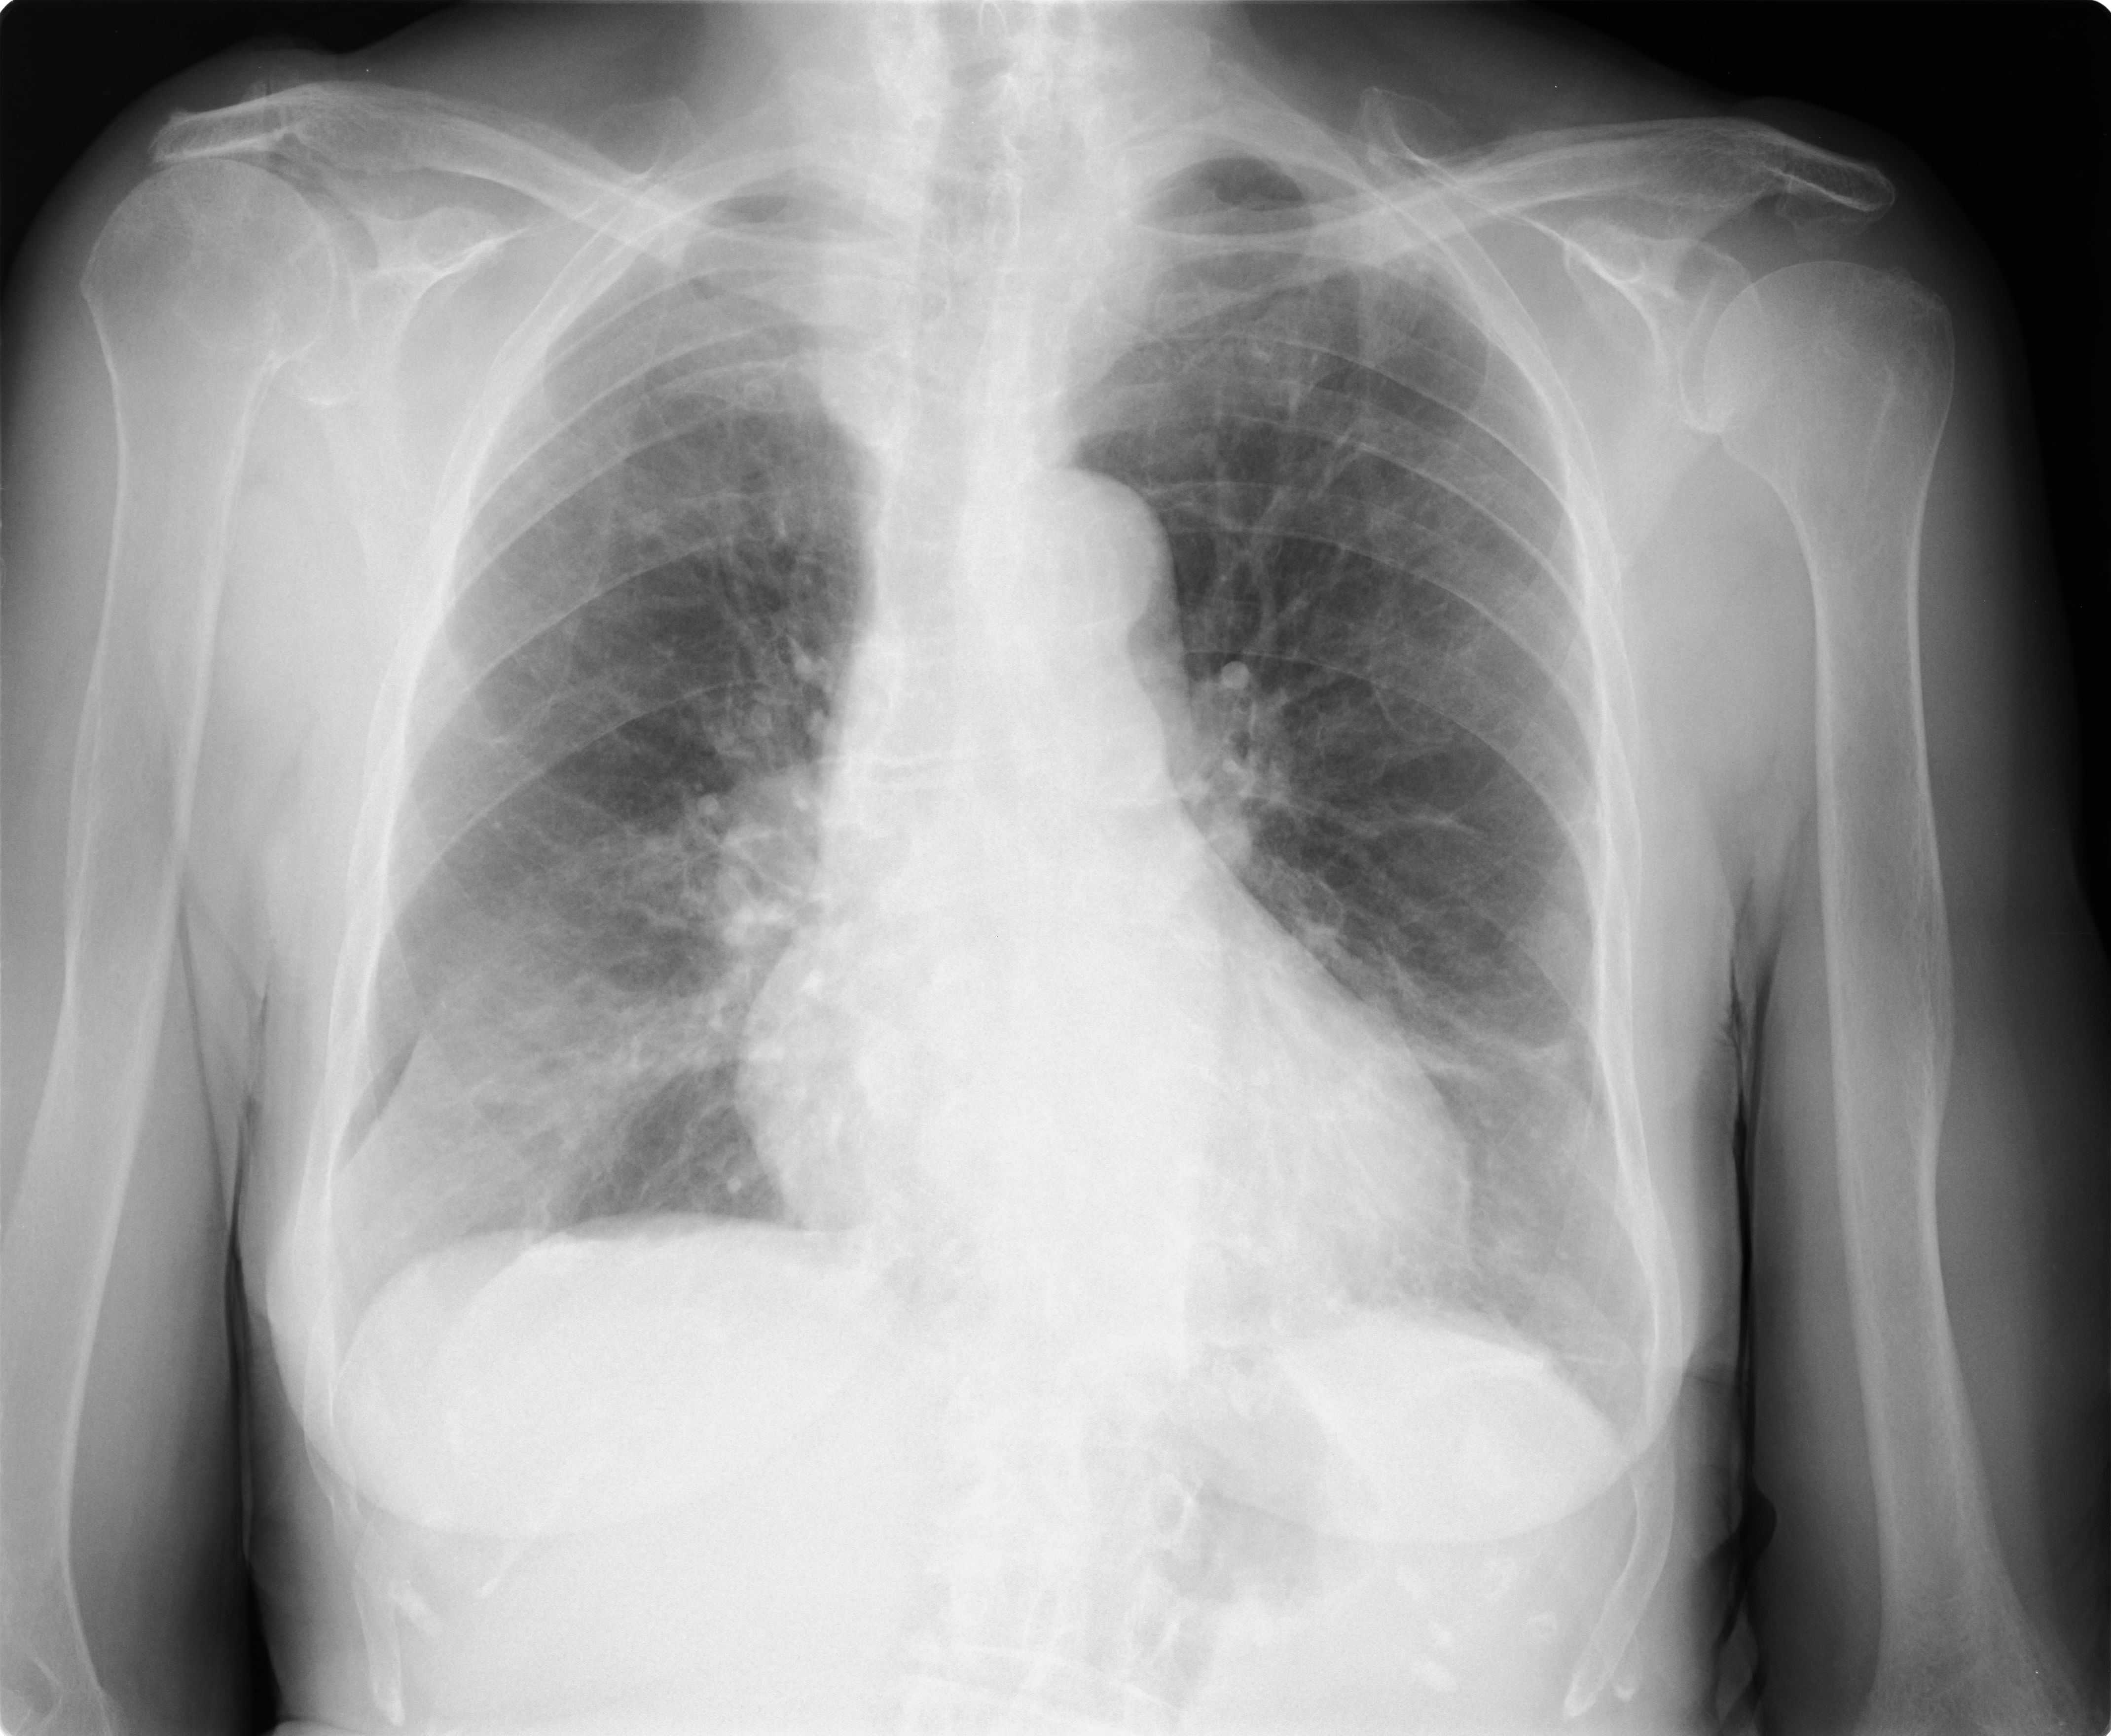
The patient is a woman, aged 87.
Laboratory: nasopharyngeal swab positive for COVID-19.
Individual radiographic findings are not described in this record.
Examination: chest radiograph.
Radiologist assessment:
Radiological finding recorded.